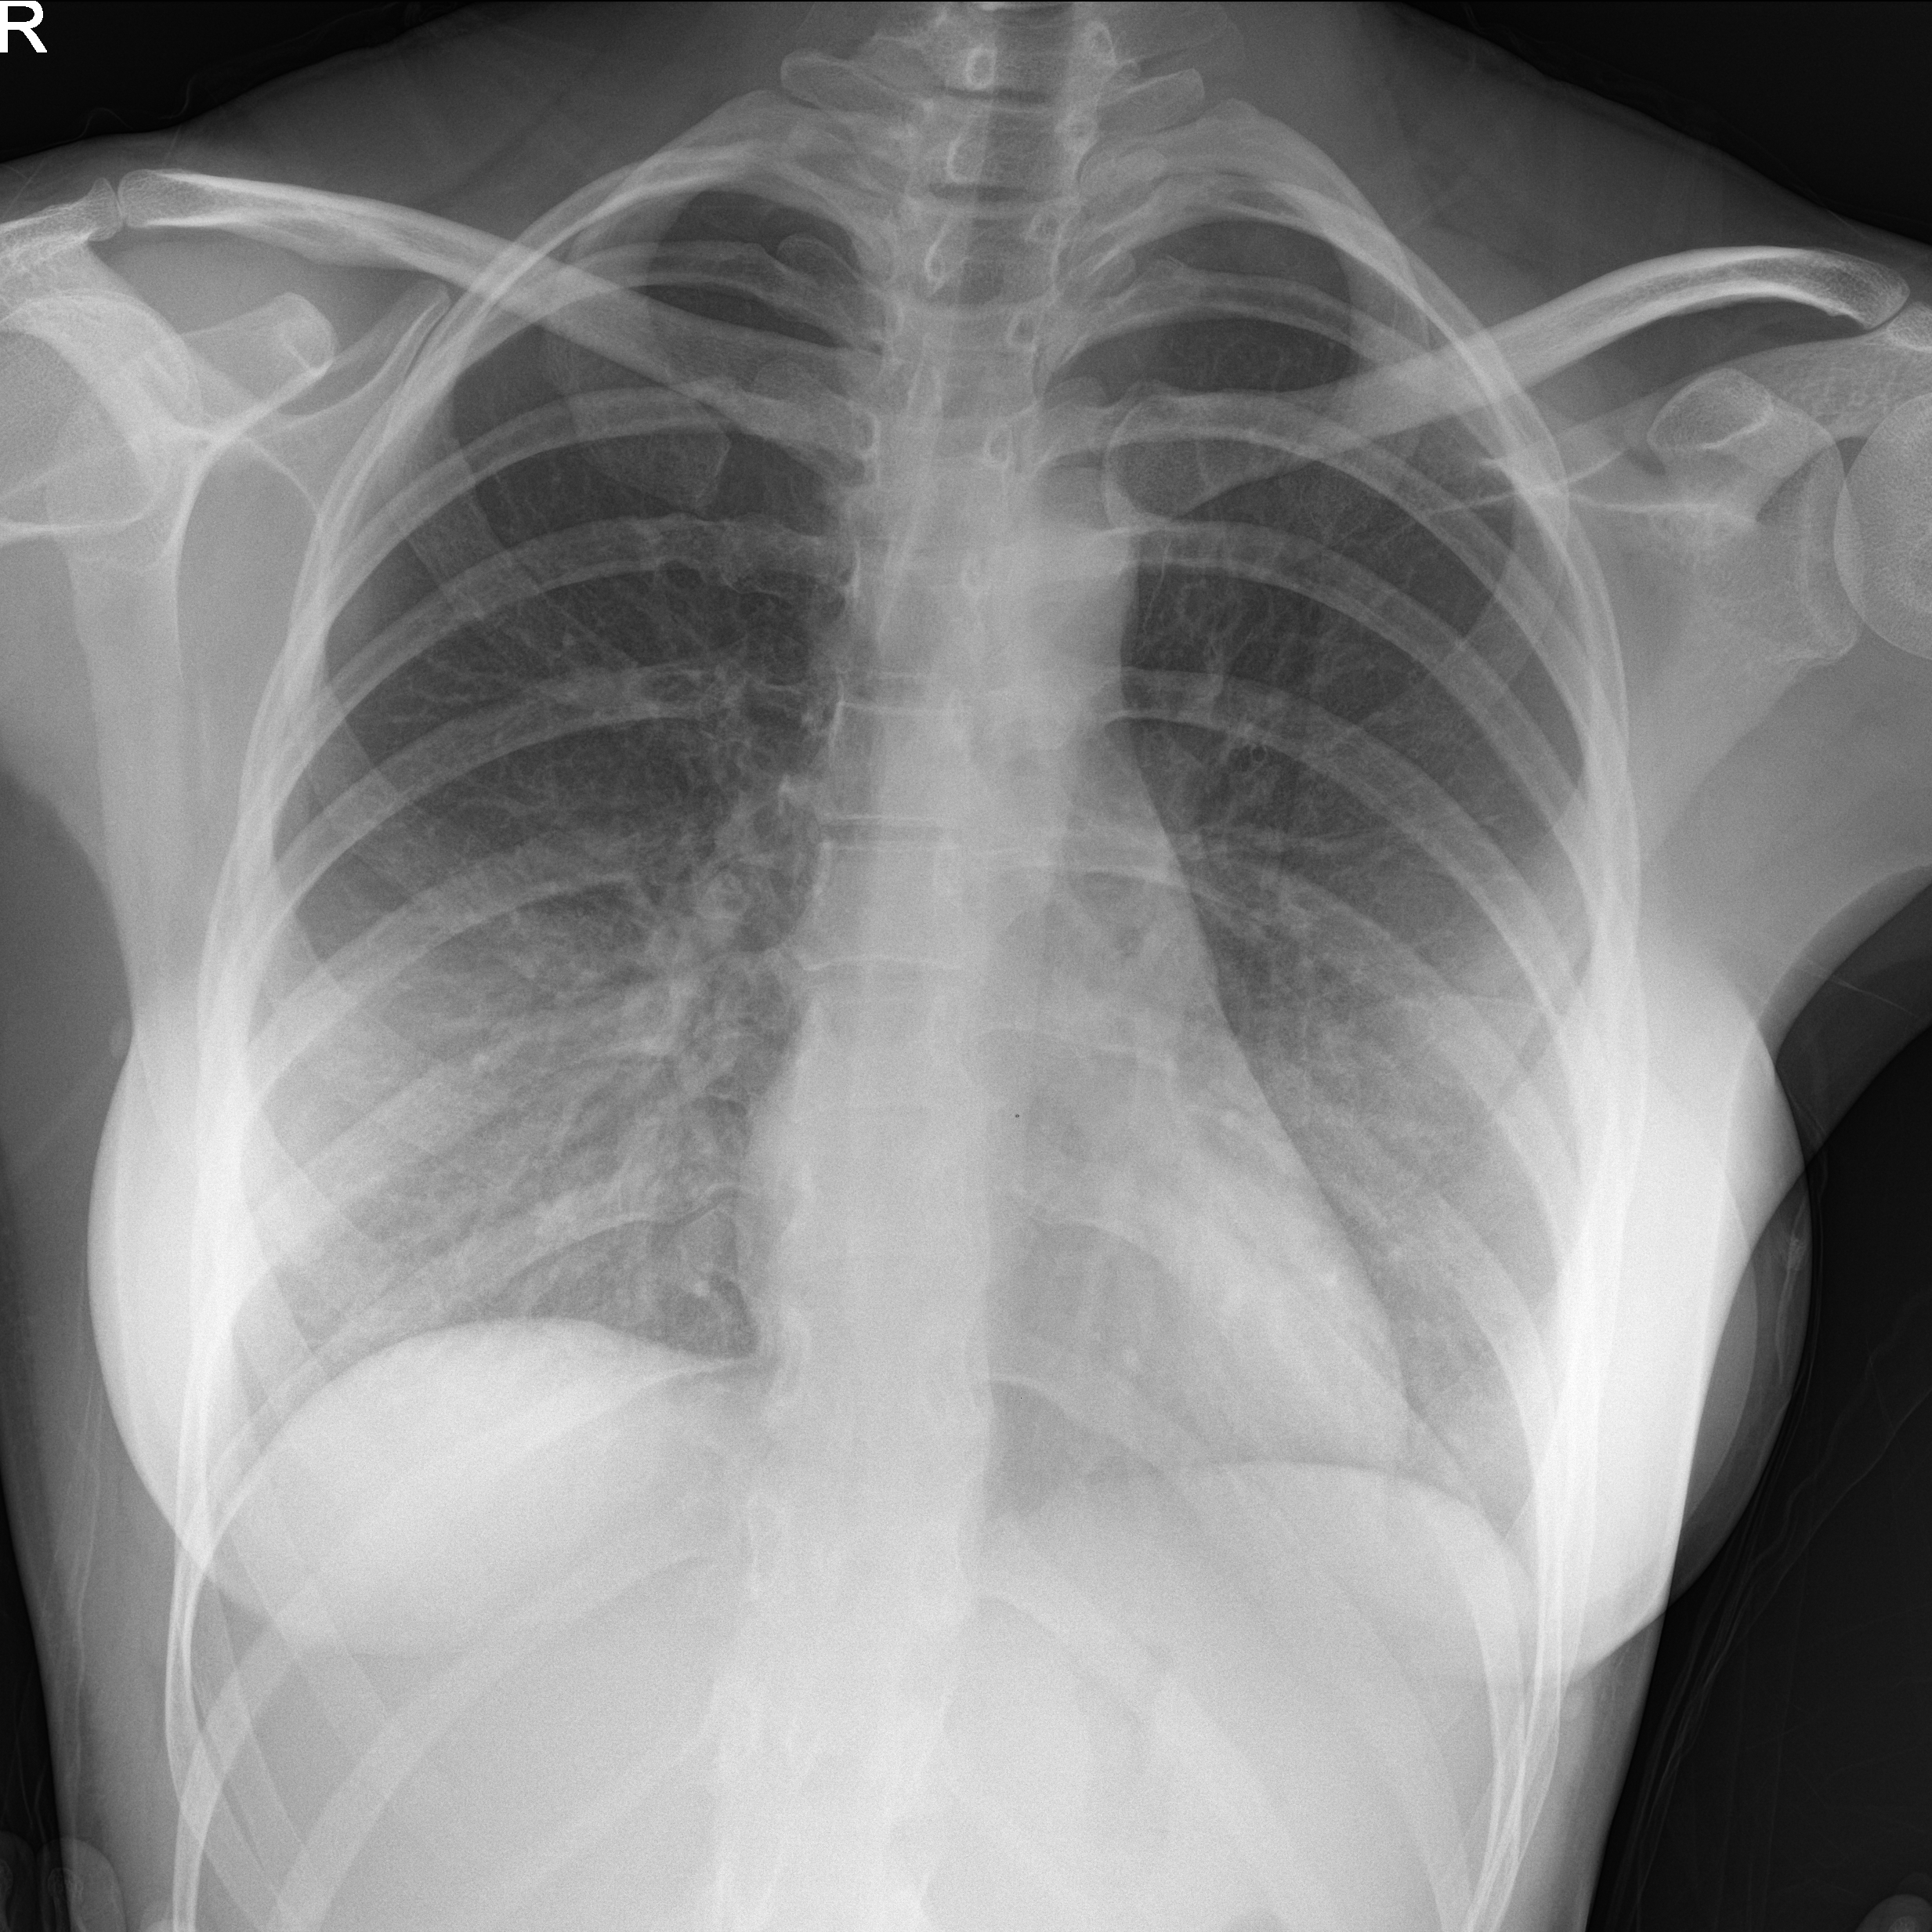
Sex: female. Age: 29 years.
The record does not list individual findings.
Examination: chest radiograph, single posteroanterior (PA) view.
SARS-CoV-2 swab:
Negative.